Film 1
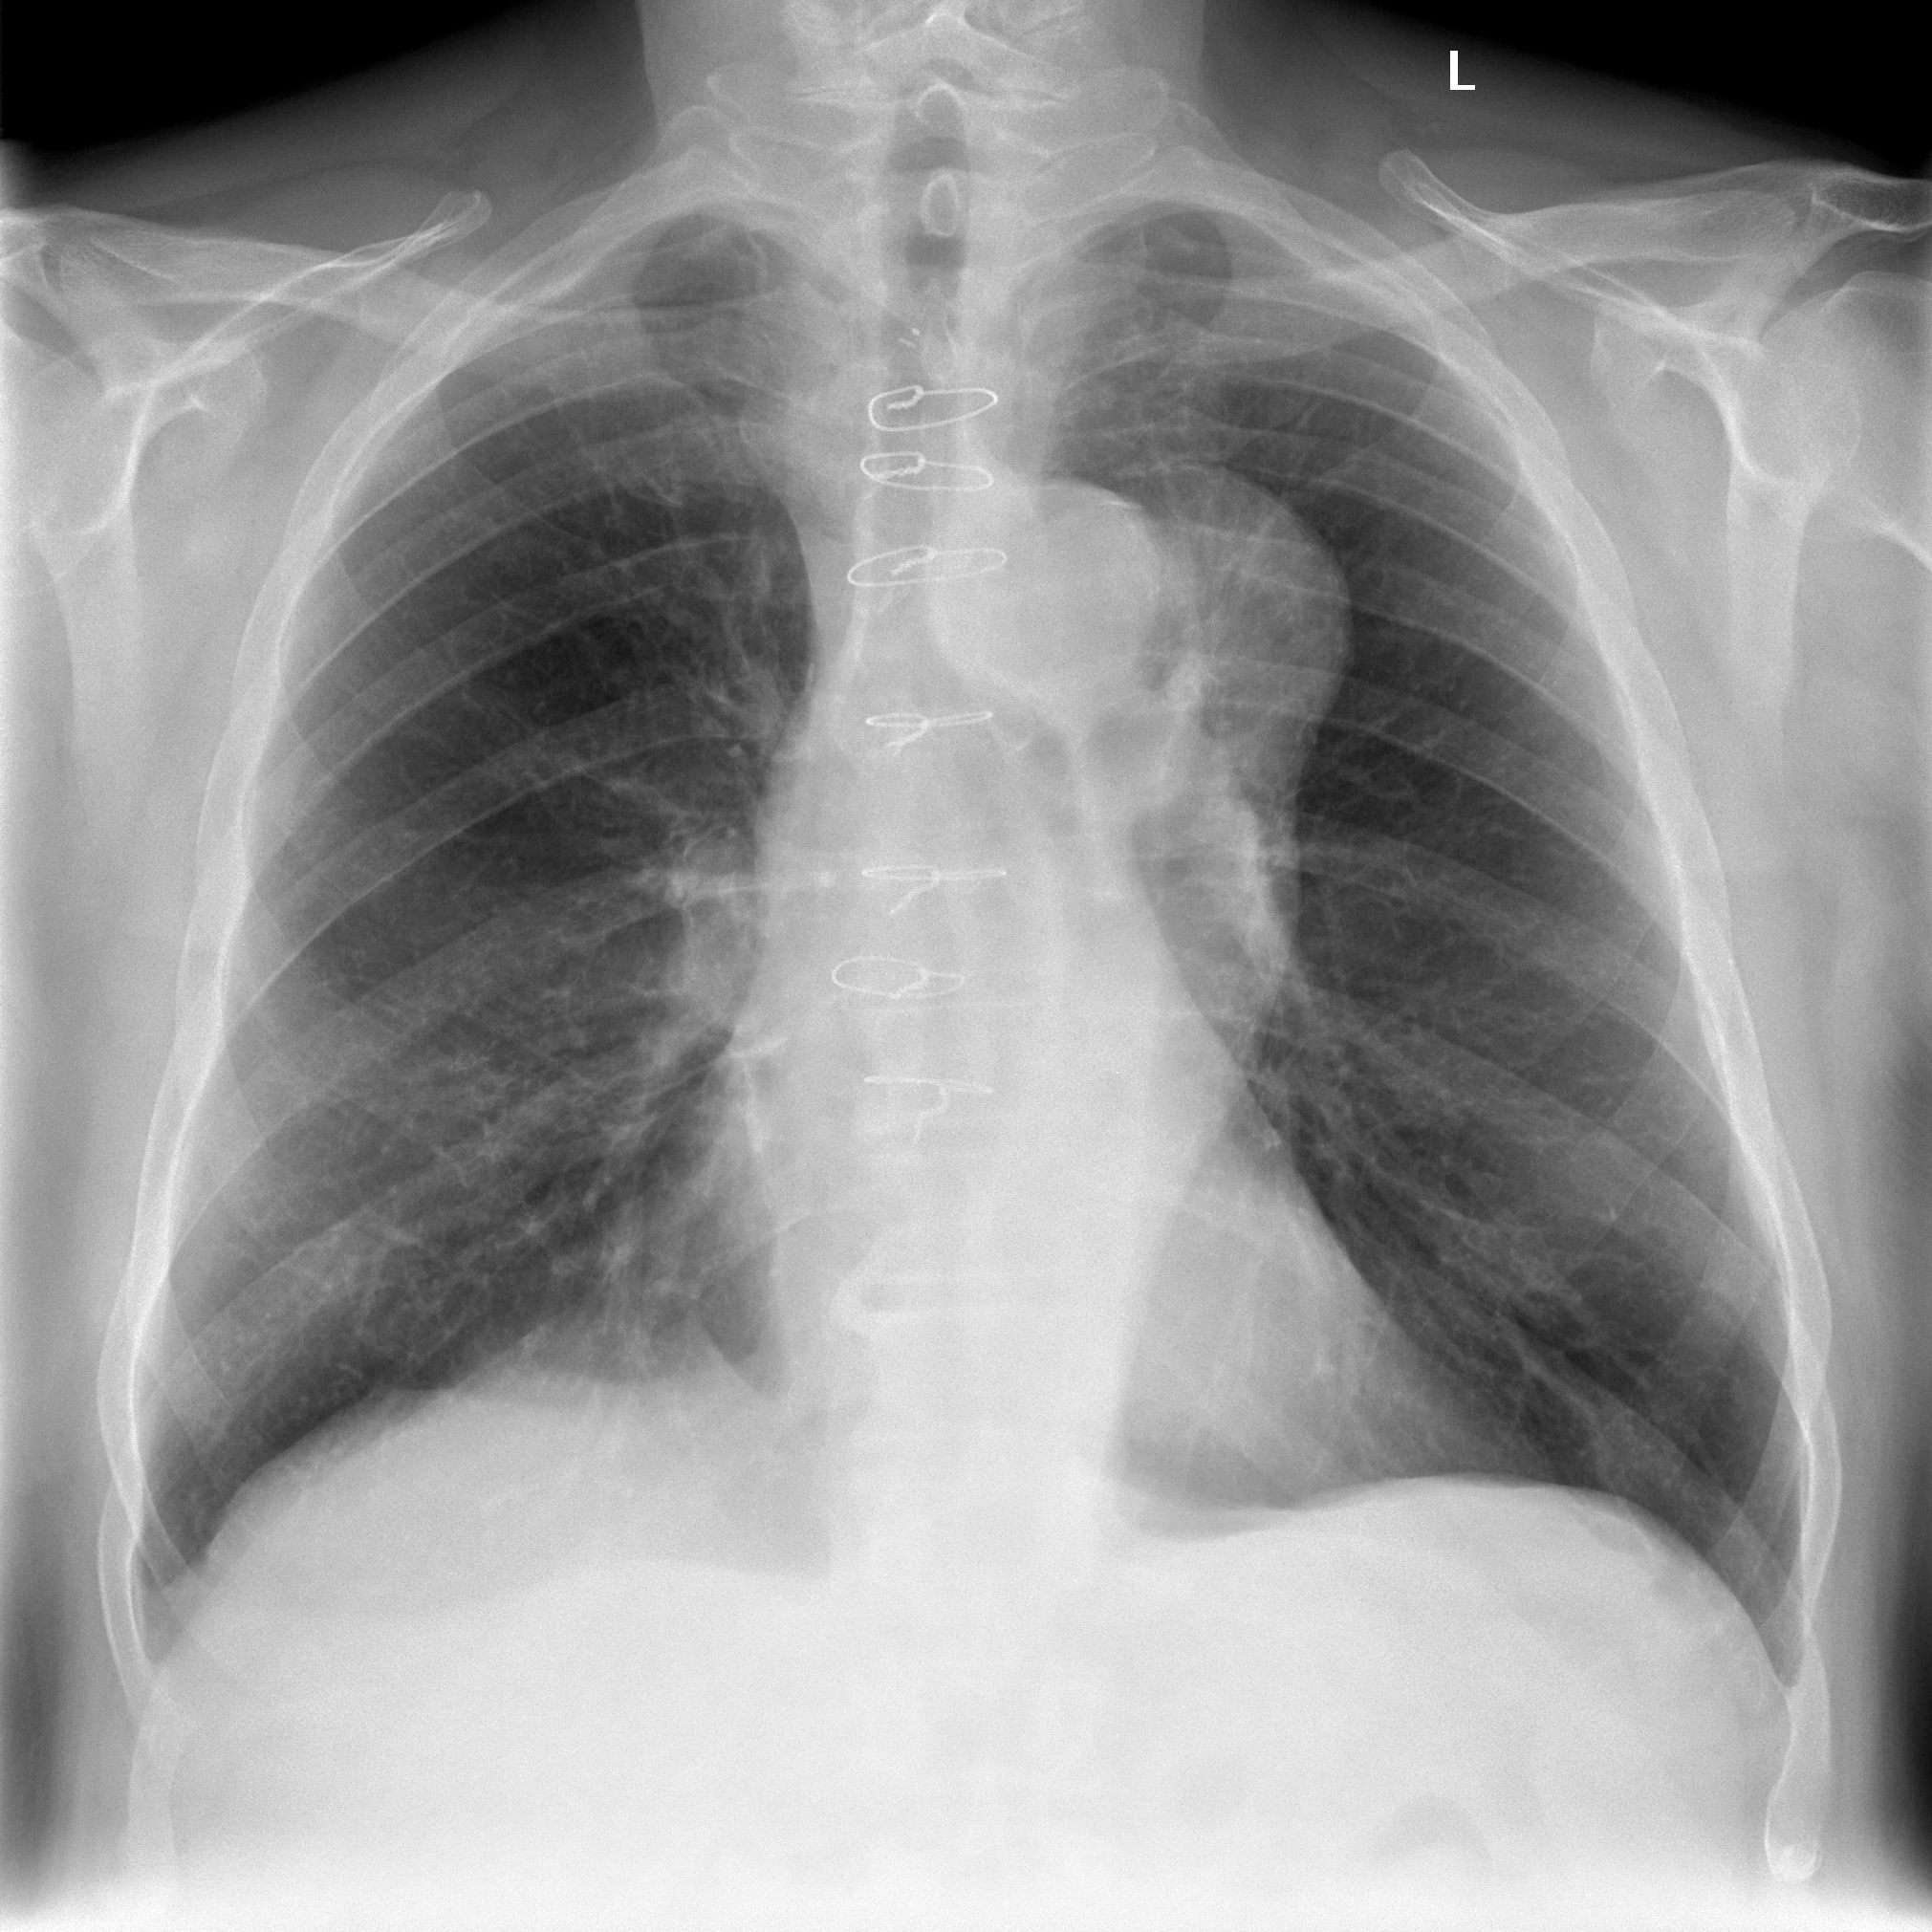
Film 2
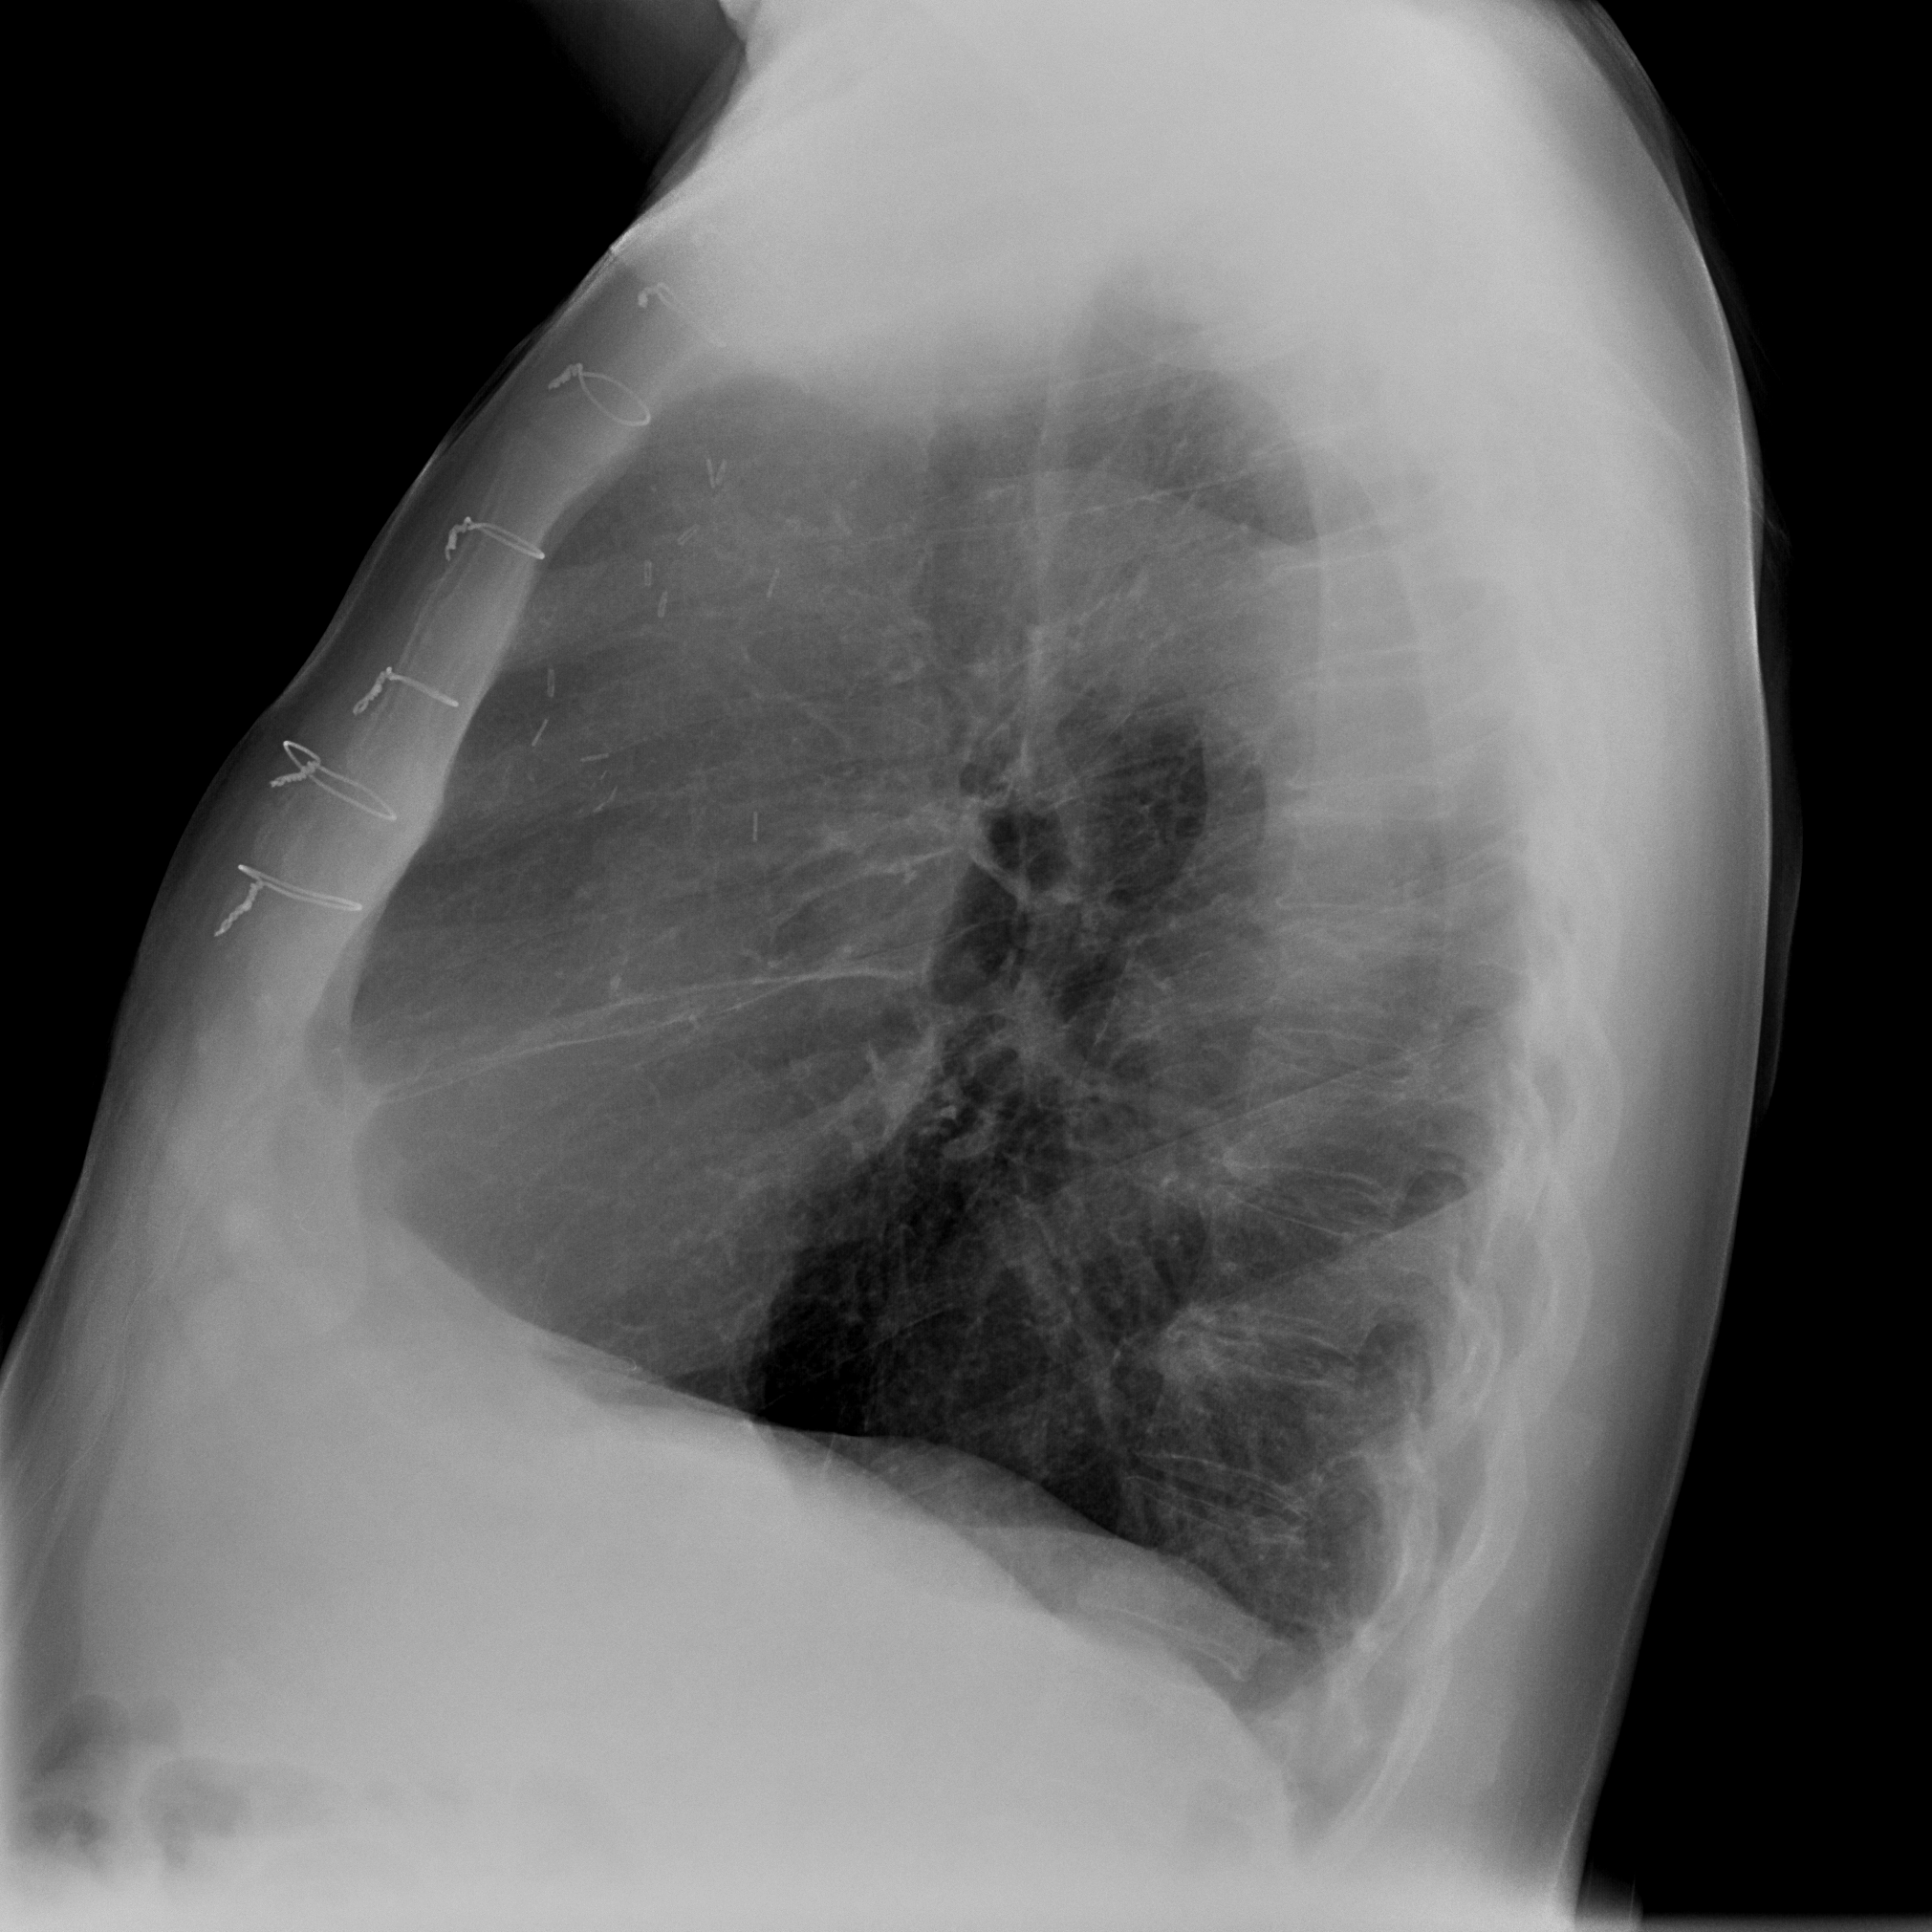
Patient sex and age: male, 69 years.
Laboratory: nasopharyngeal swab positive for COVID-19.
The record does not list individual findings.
Examination: chest radiography. Views: PA (Film 1), lateral (Film 2).
No apparent lung pathology was recorded.